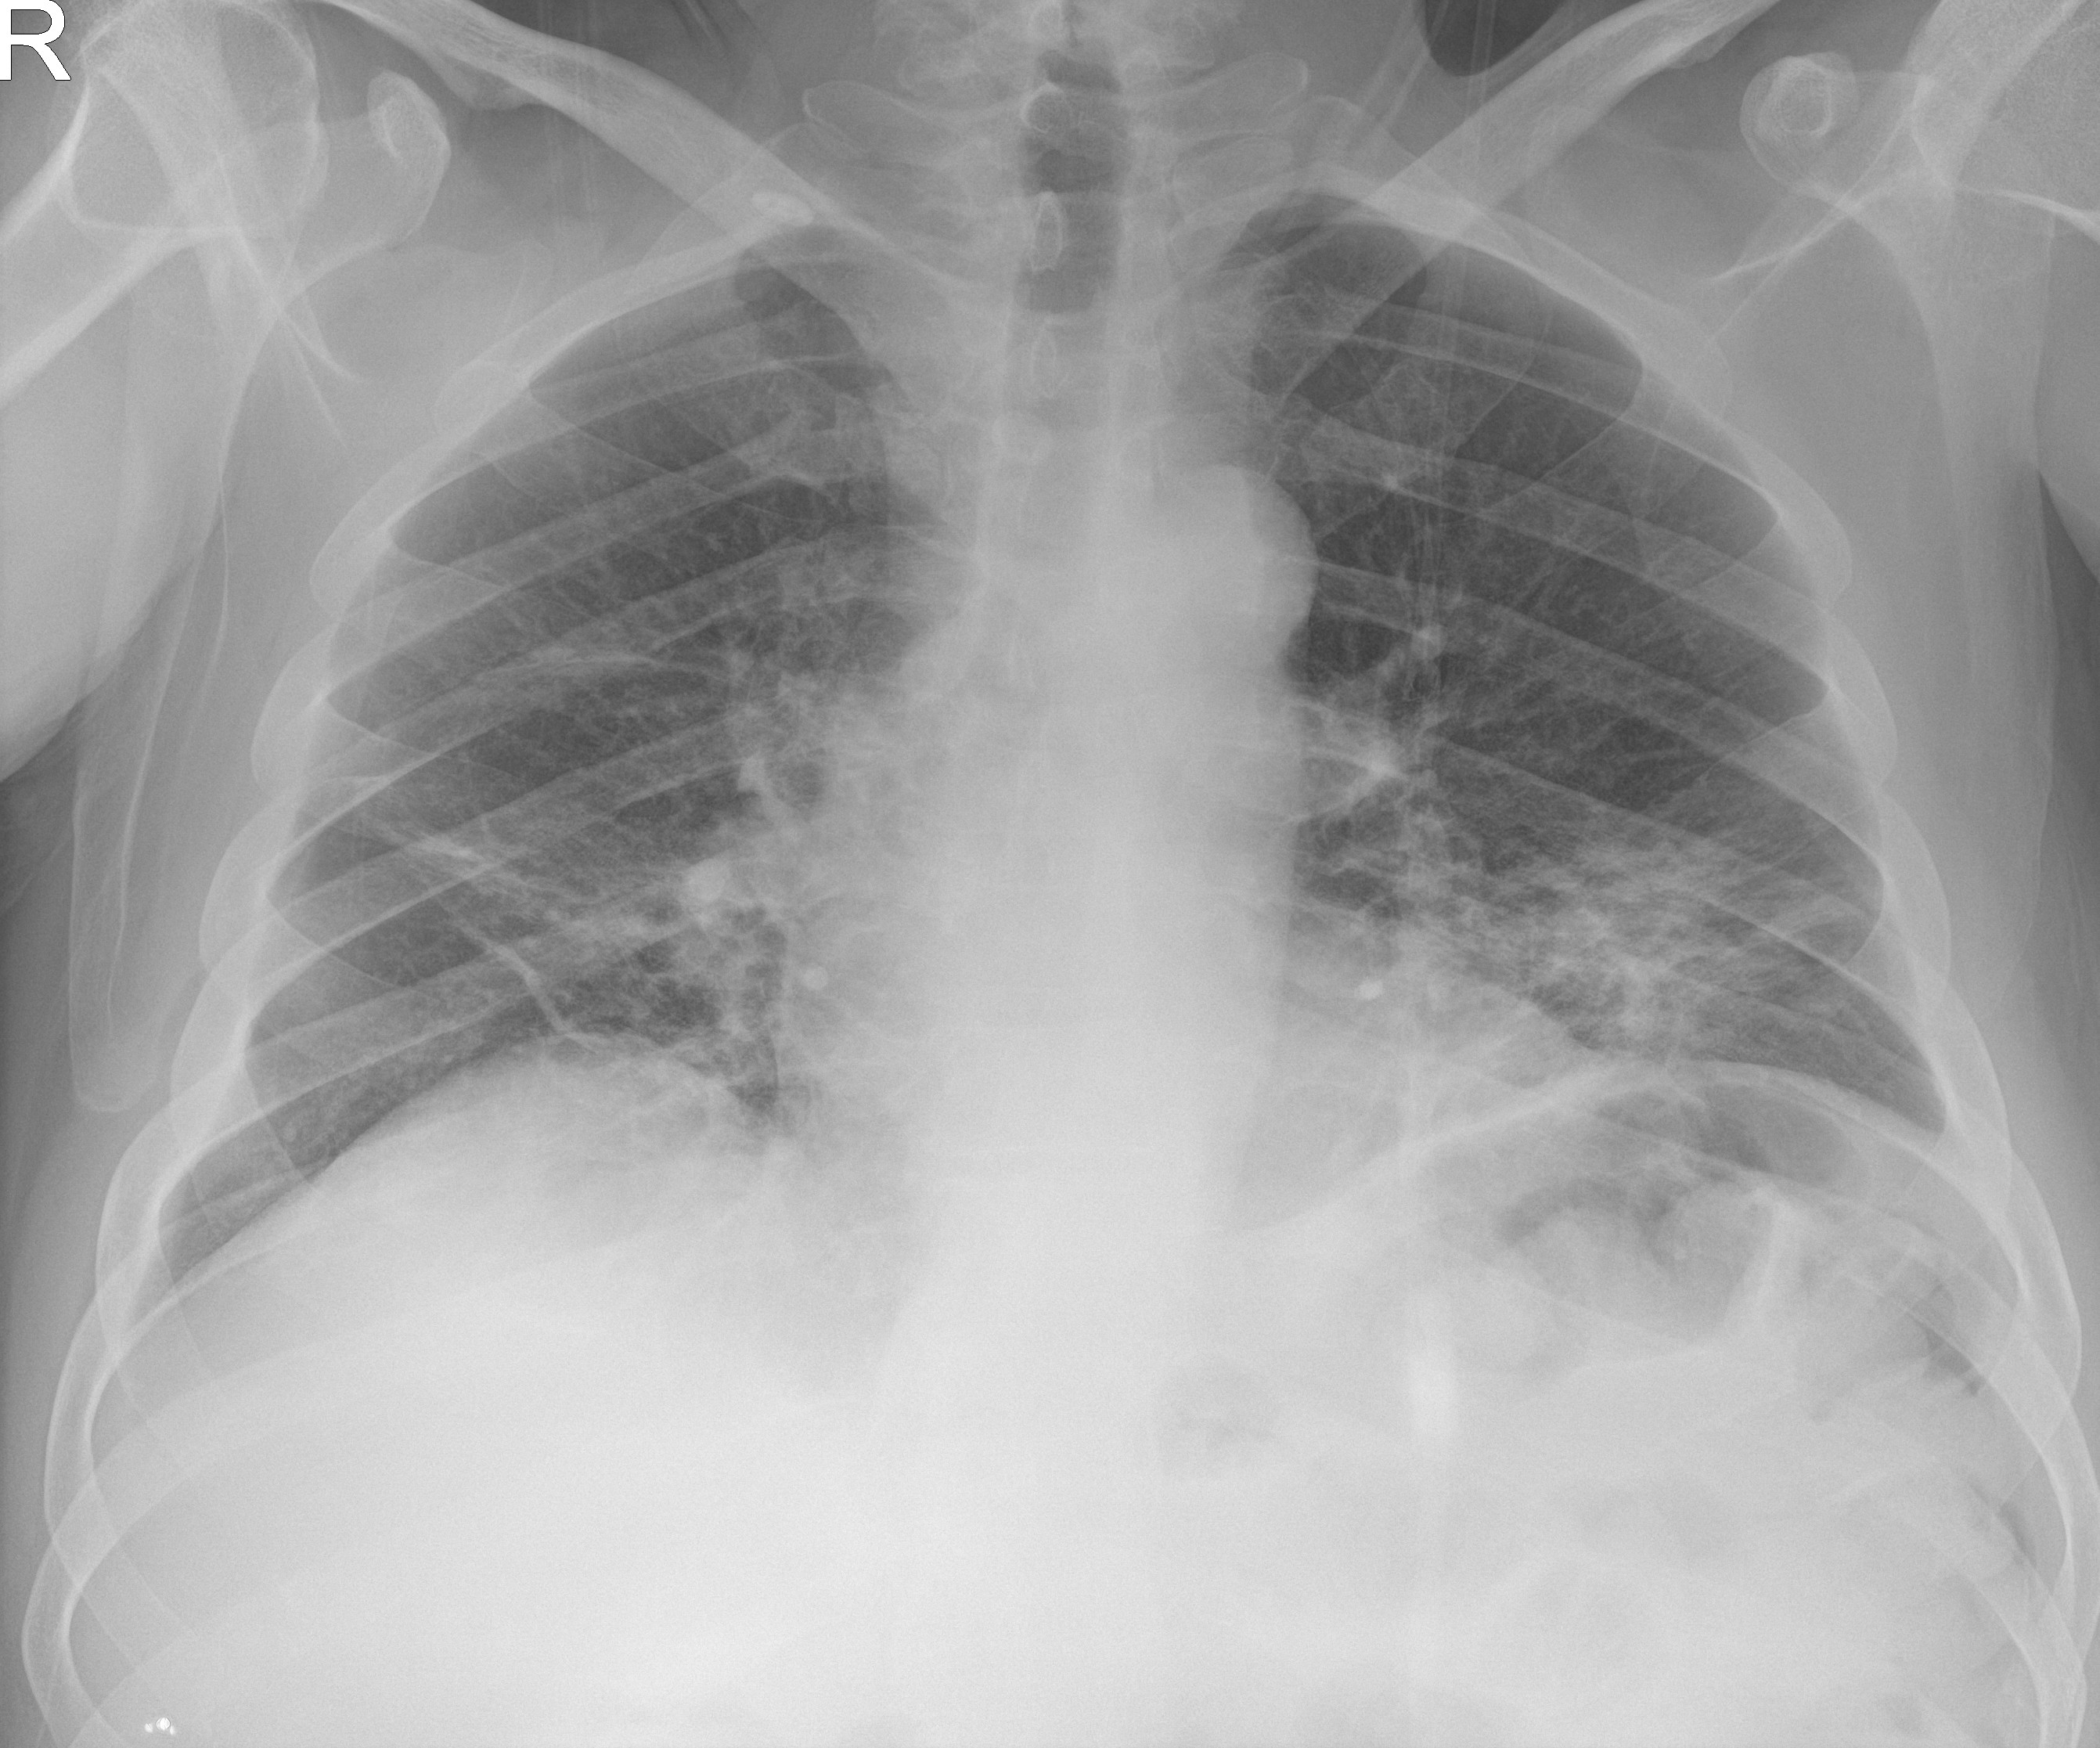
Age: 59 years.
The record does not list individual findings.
{
  "exam": "chest radiograph",
  "sex": "male",
  "covid19_swab": "positive (virus detected)"
}